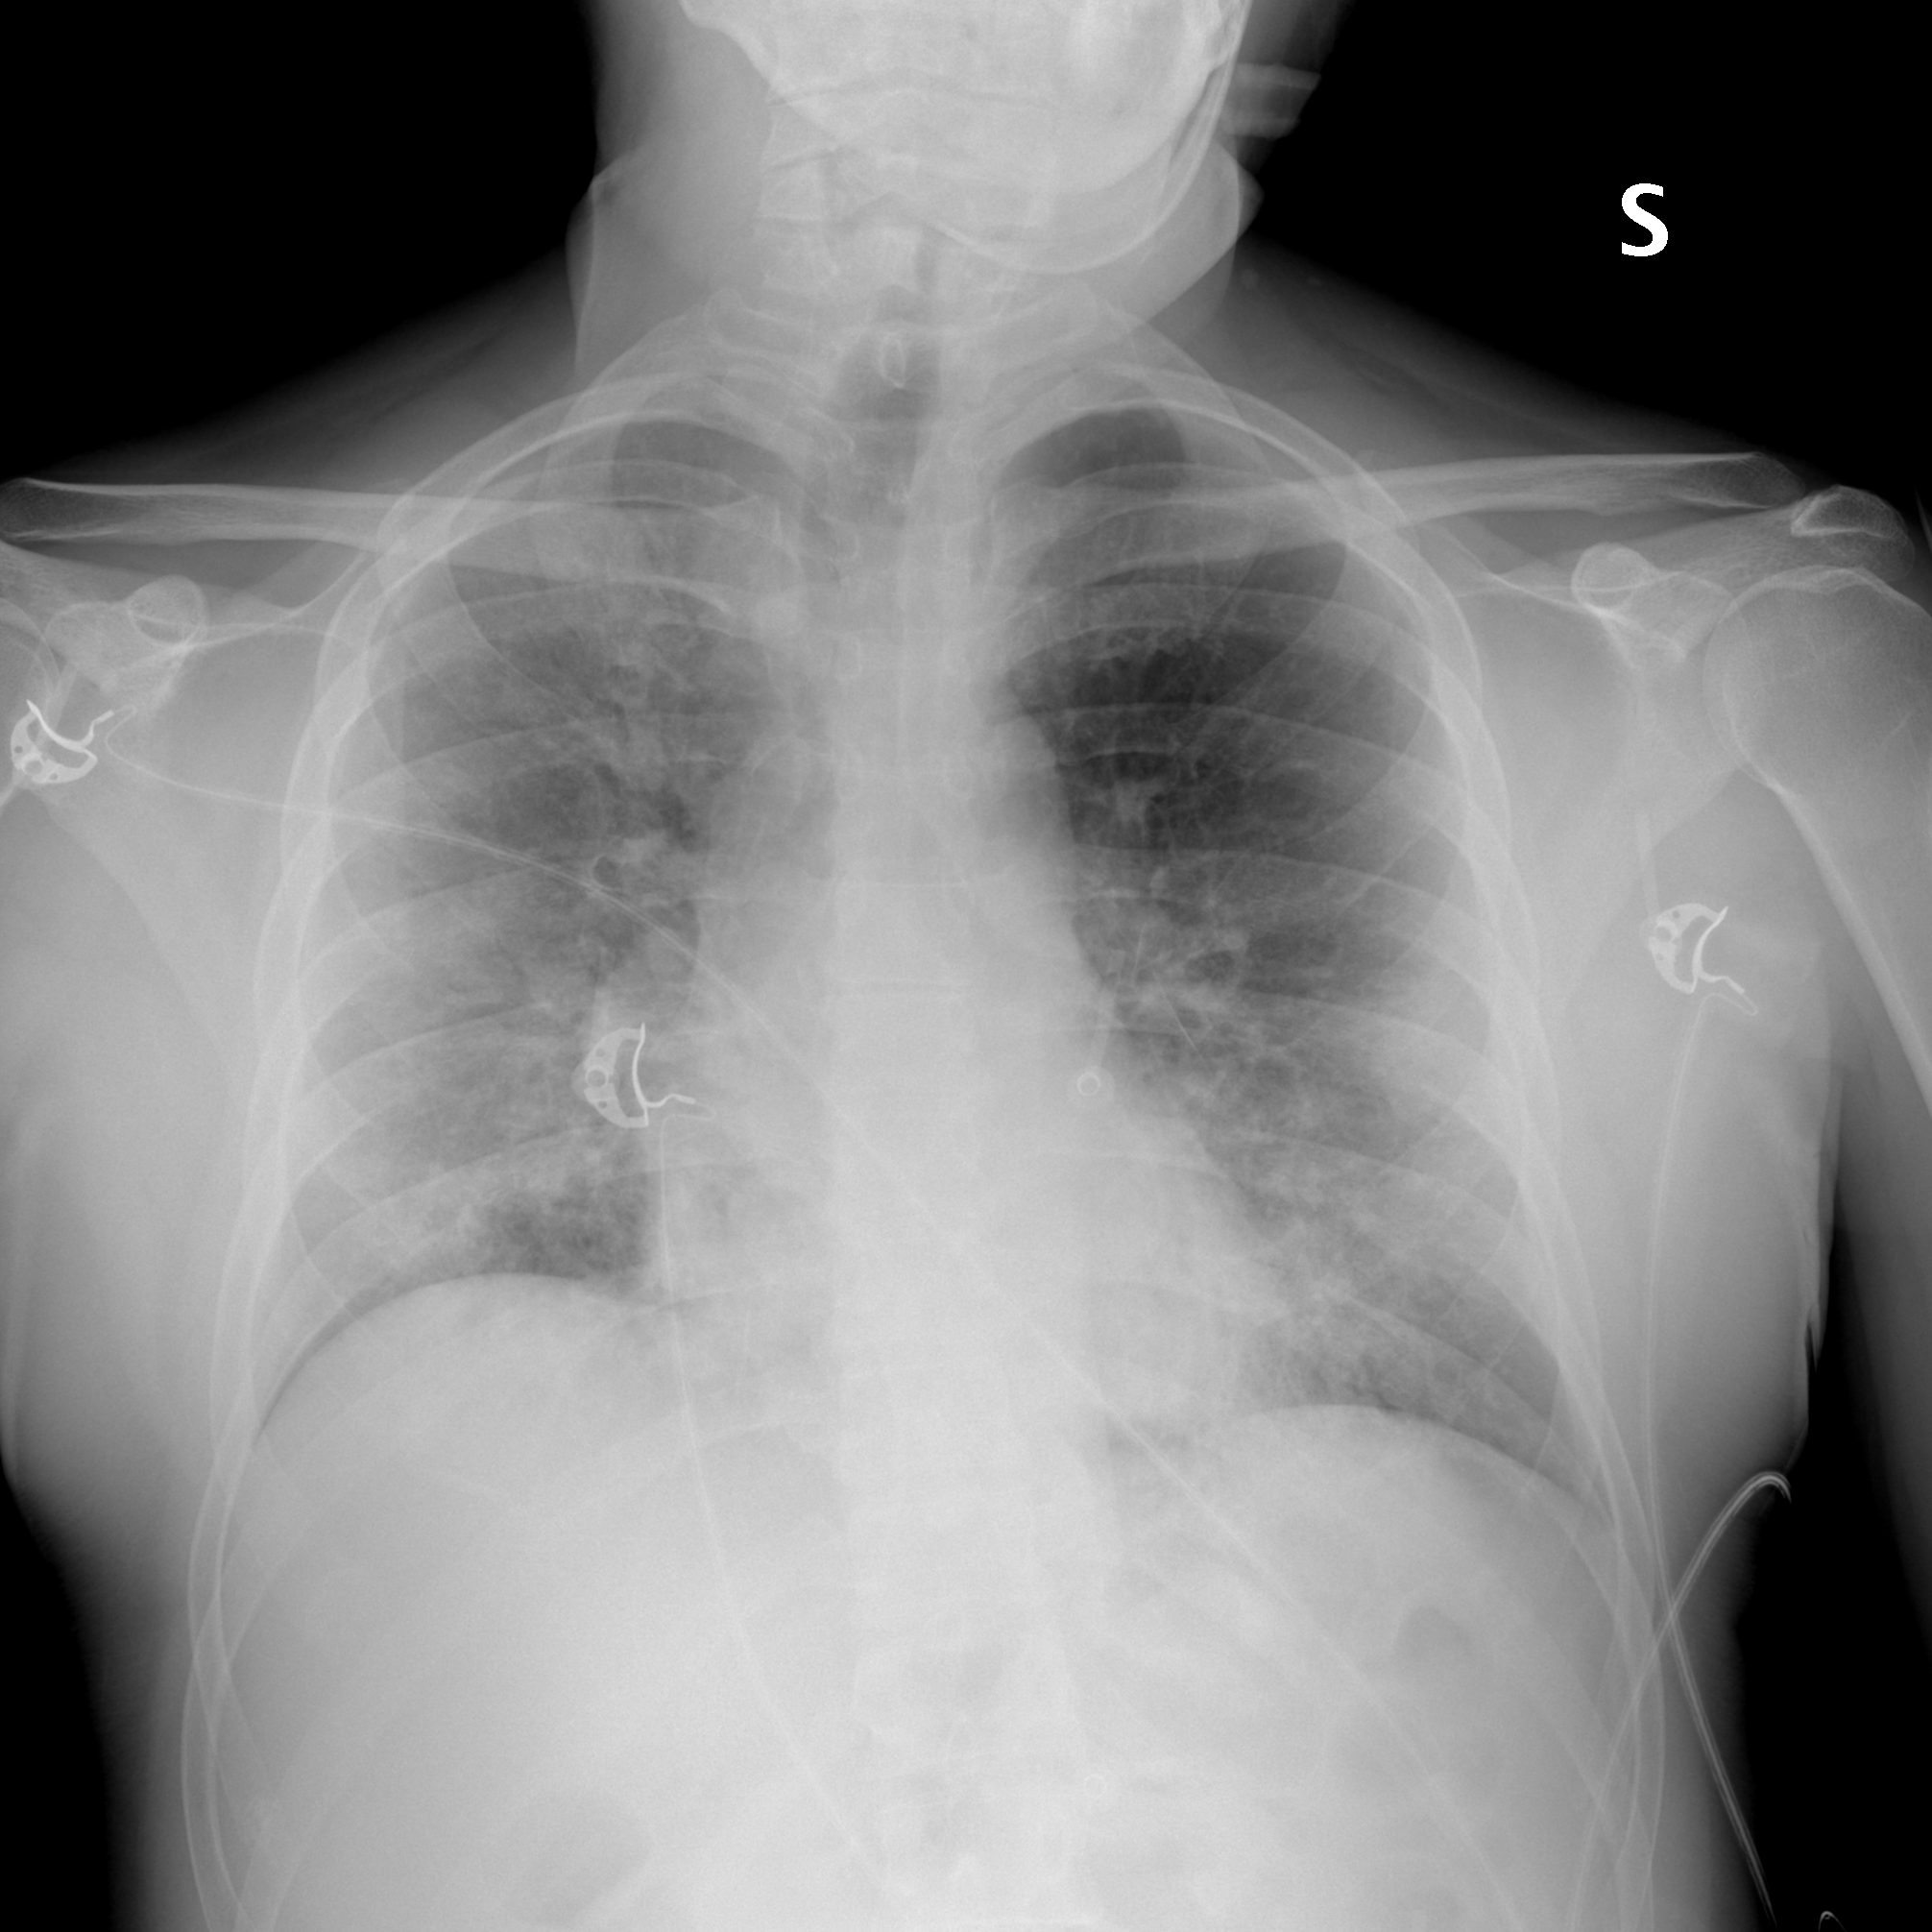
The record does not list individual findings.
This is a chest radiograph in the AP projection.
Laboratory testing of a nasopharyngeal swab was positive for SARS-CoV-2.